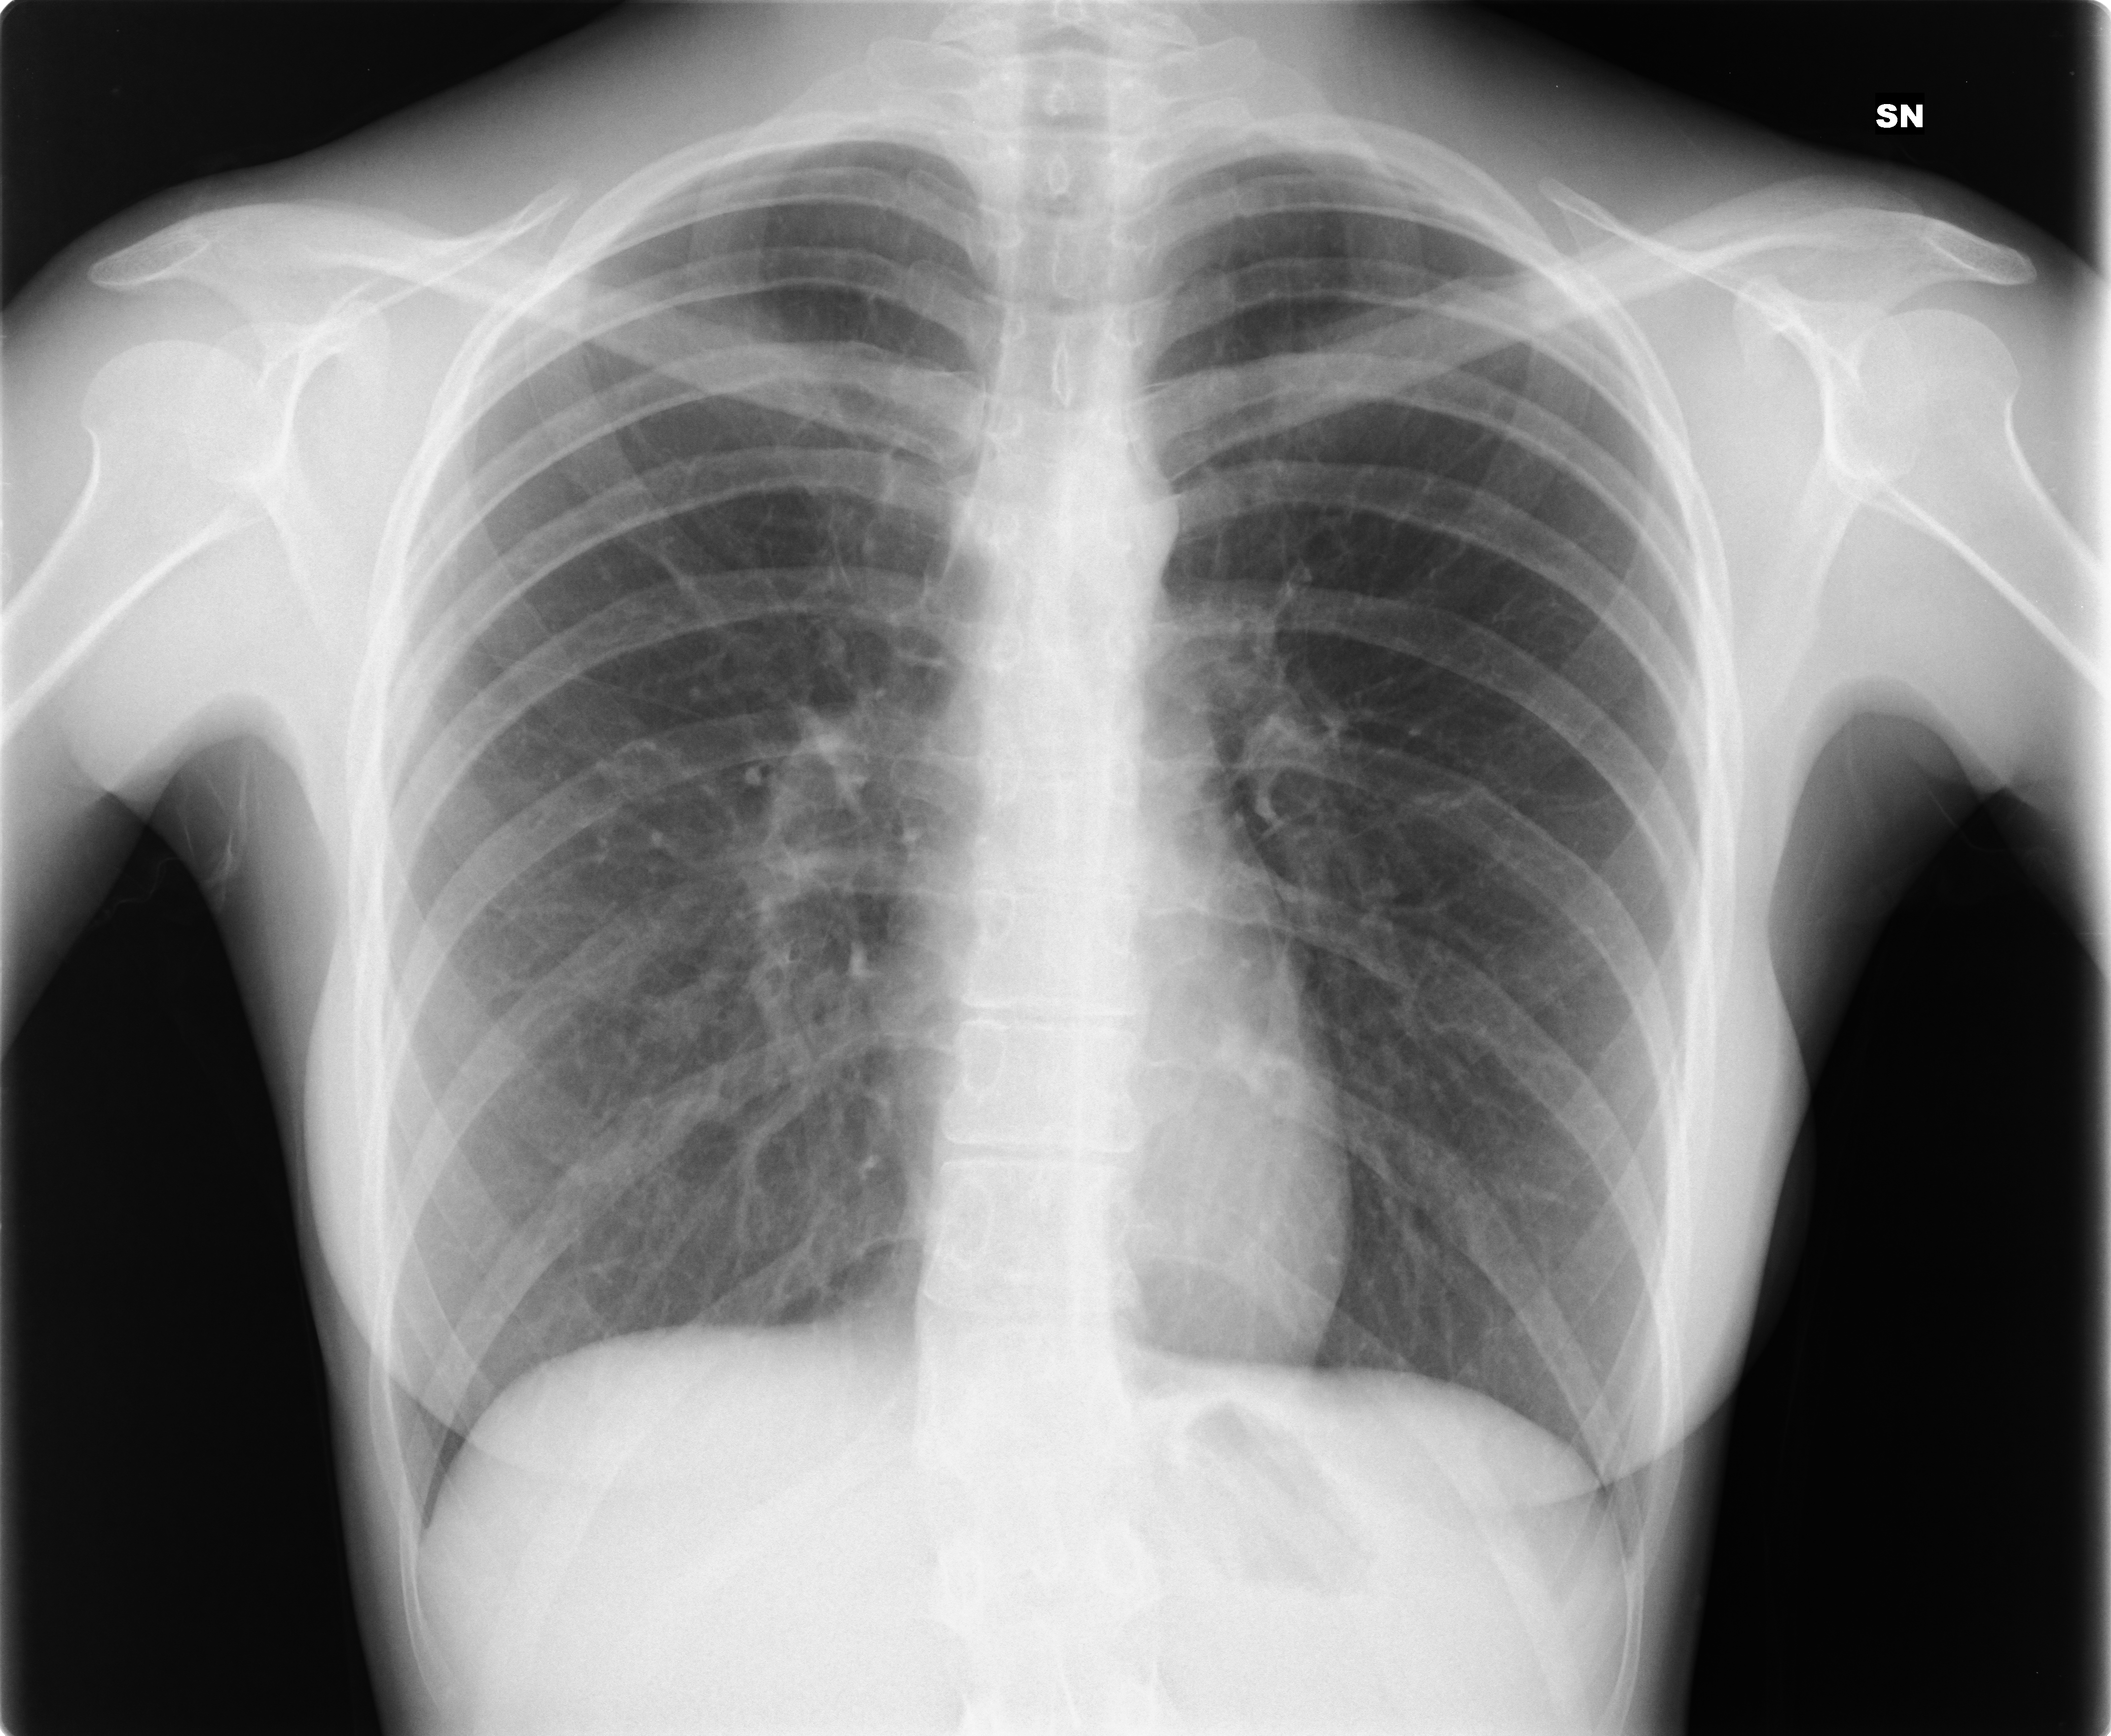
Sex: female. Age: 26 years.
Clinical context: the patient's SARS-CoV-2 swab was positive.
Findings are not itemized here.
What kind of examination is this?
Chest X-ray (CXR).
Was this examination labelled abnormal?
No. Review by radiologists found no apparent lung pathology.